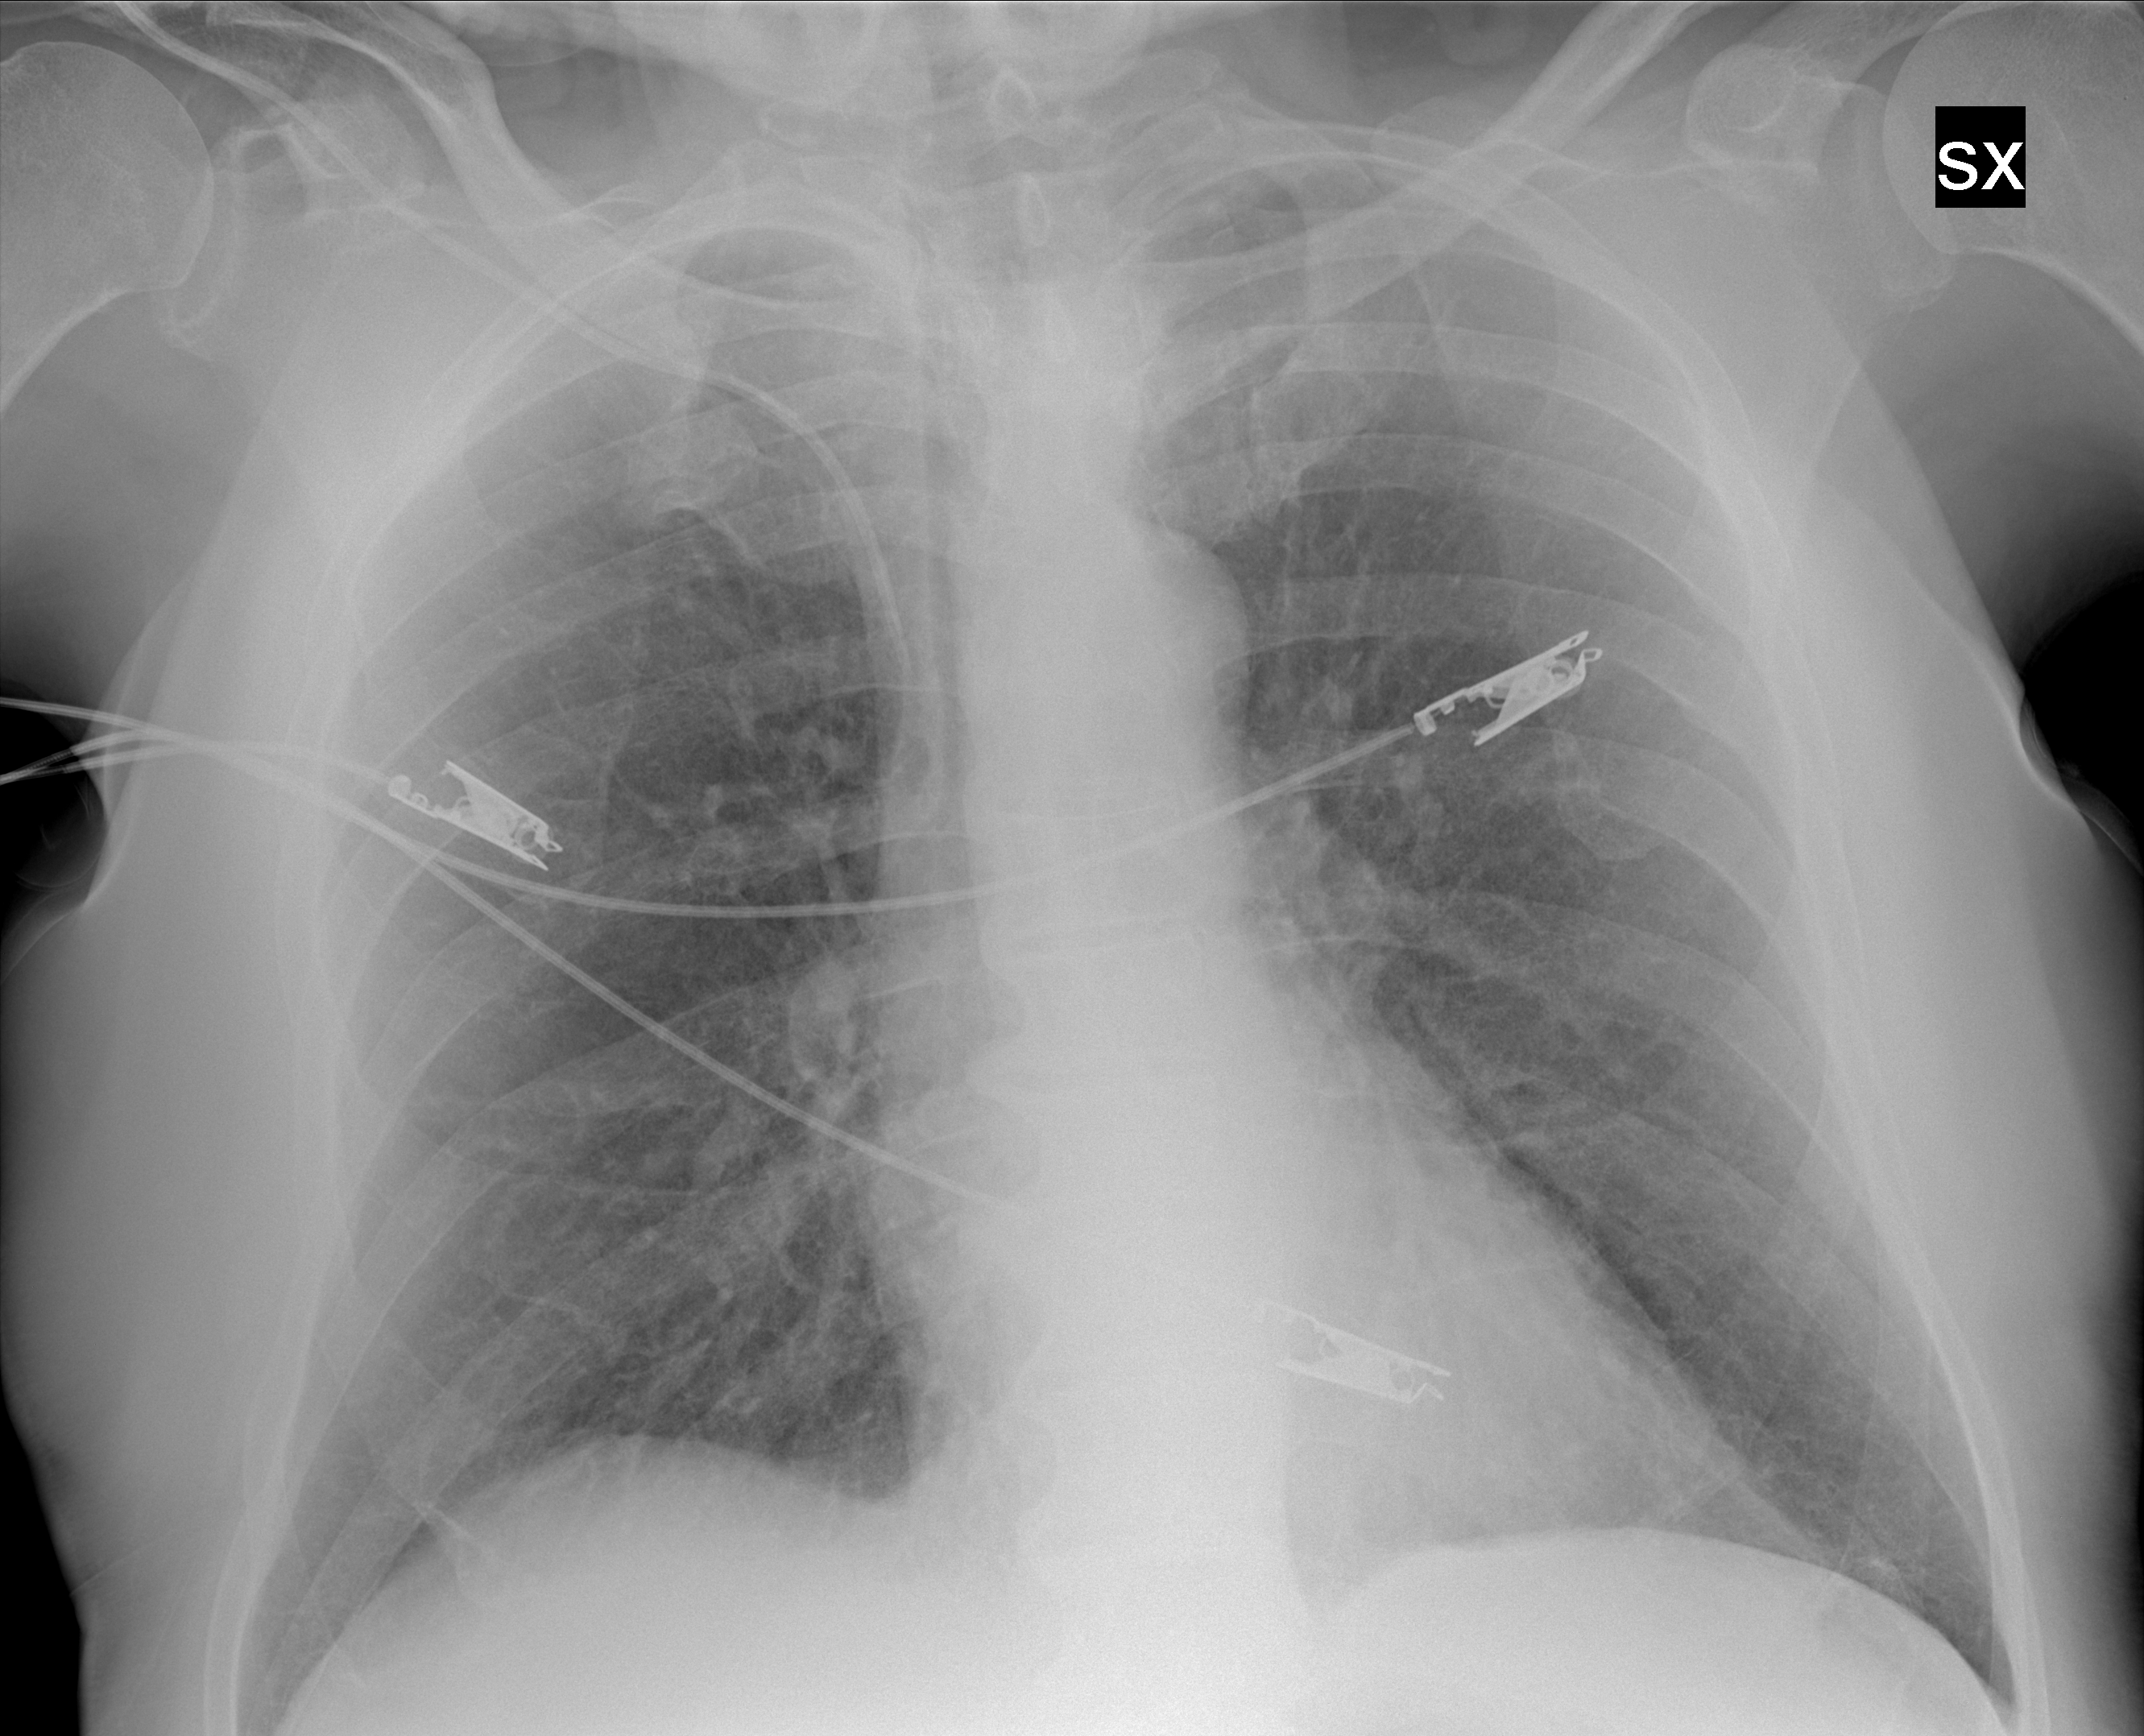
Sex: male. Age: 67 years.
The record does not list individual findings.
Examination: chest radiograph, single AP view.
The patient's COVID-19 swab test came back positive.
Radiologists recorded no apparent lung abnormality.